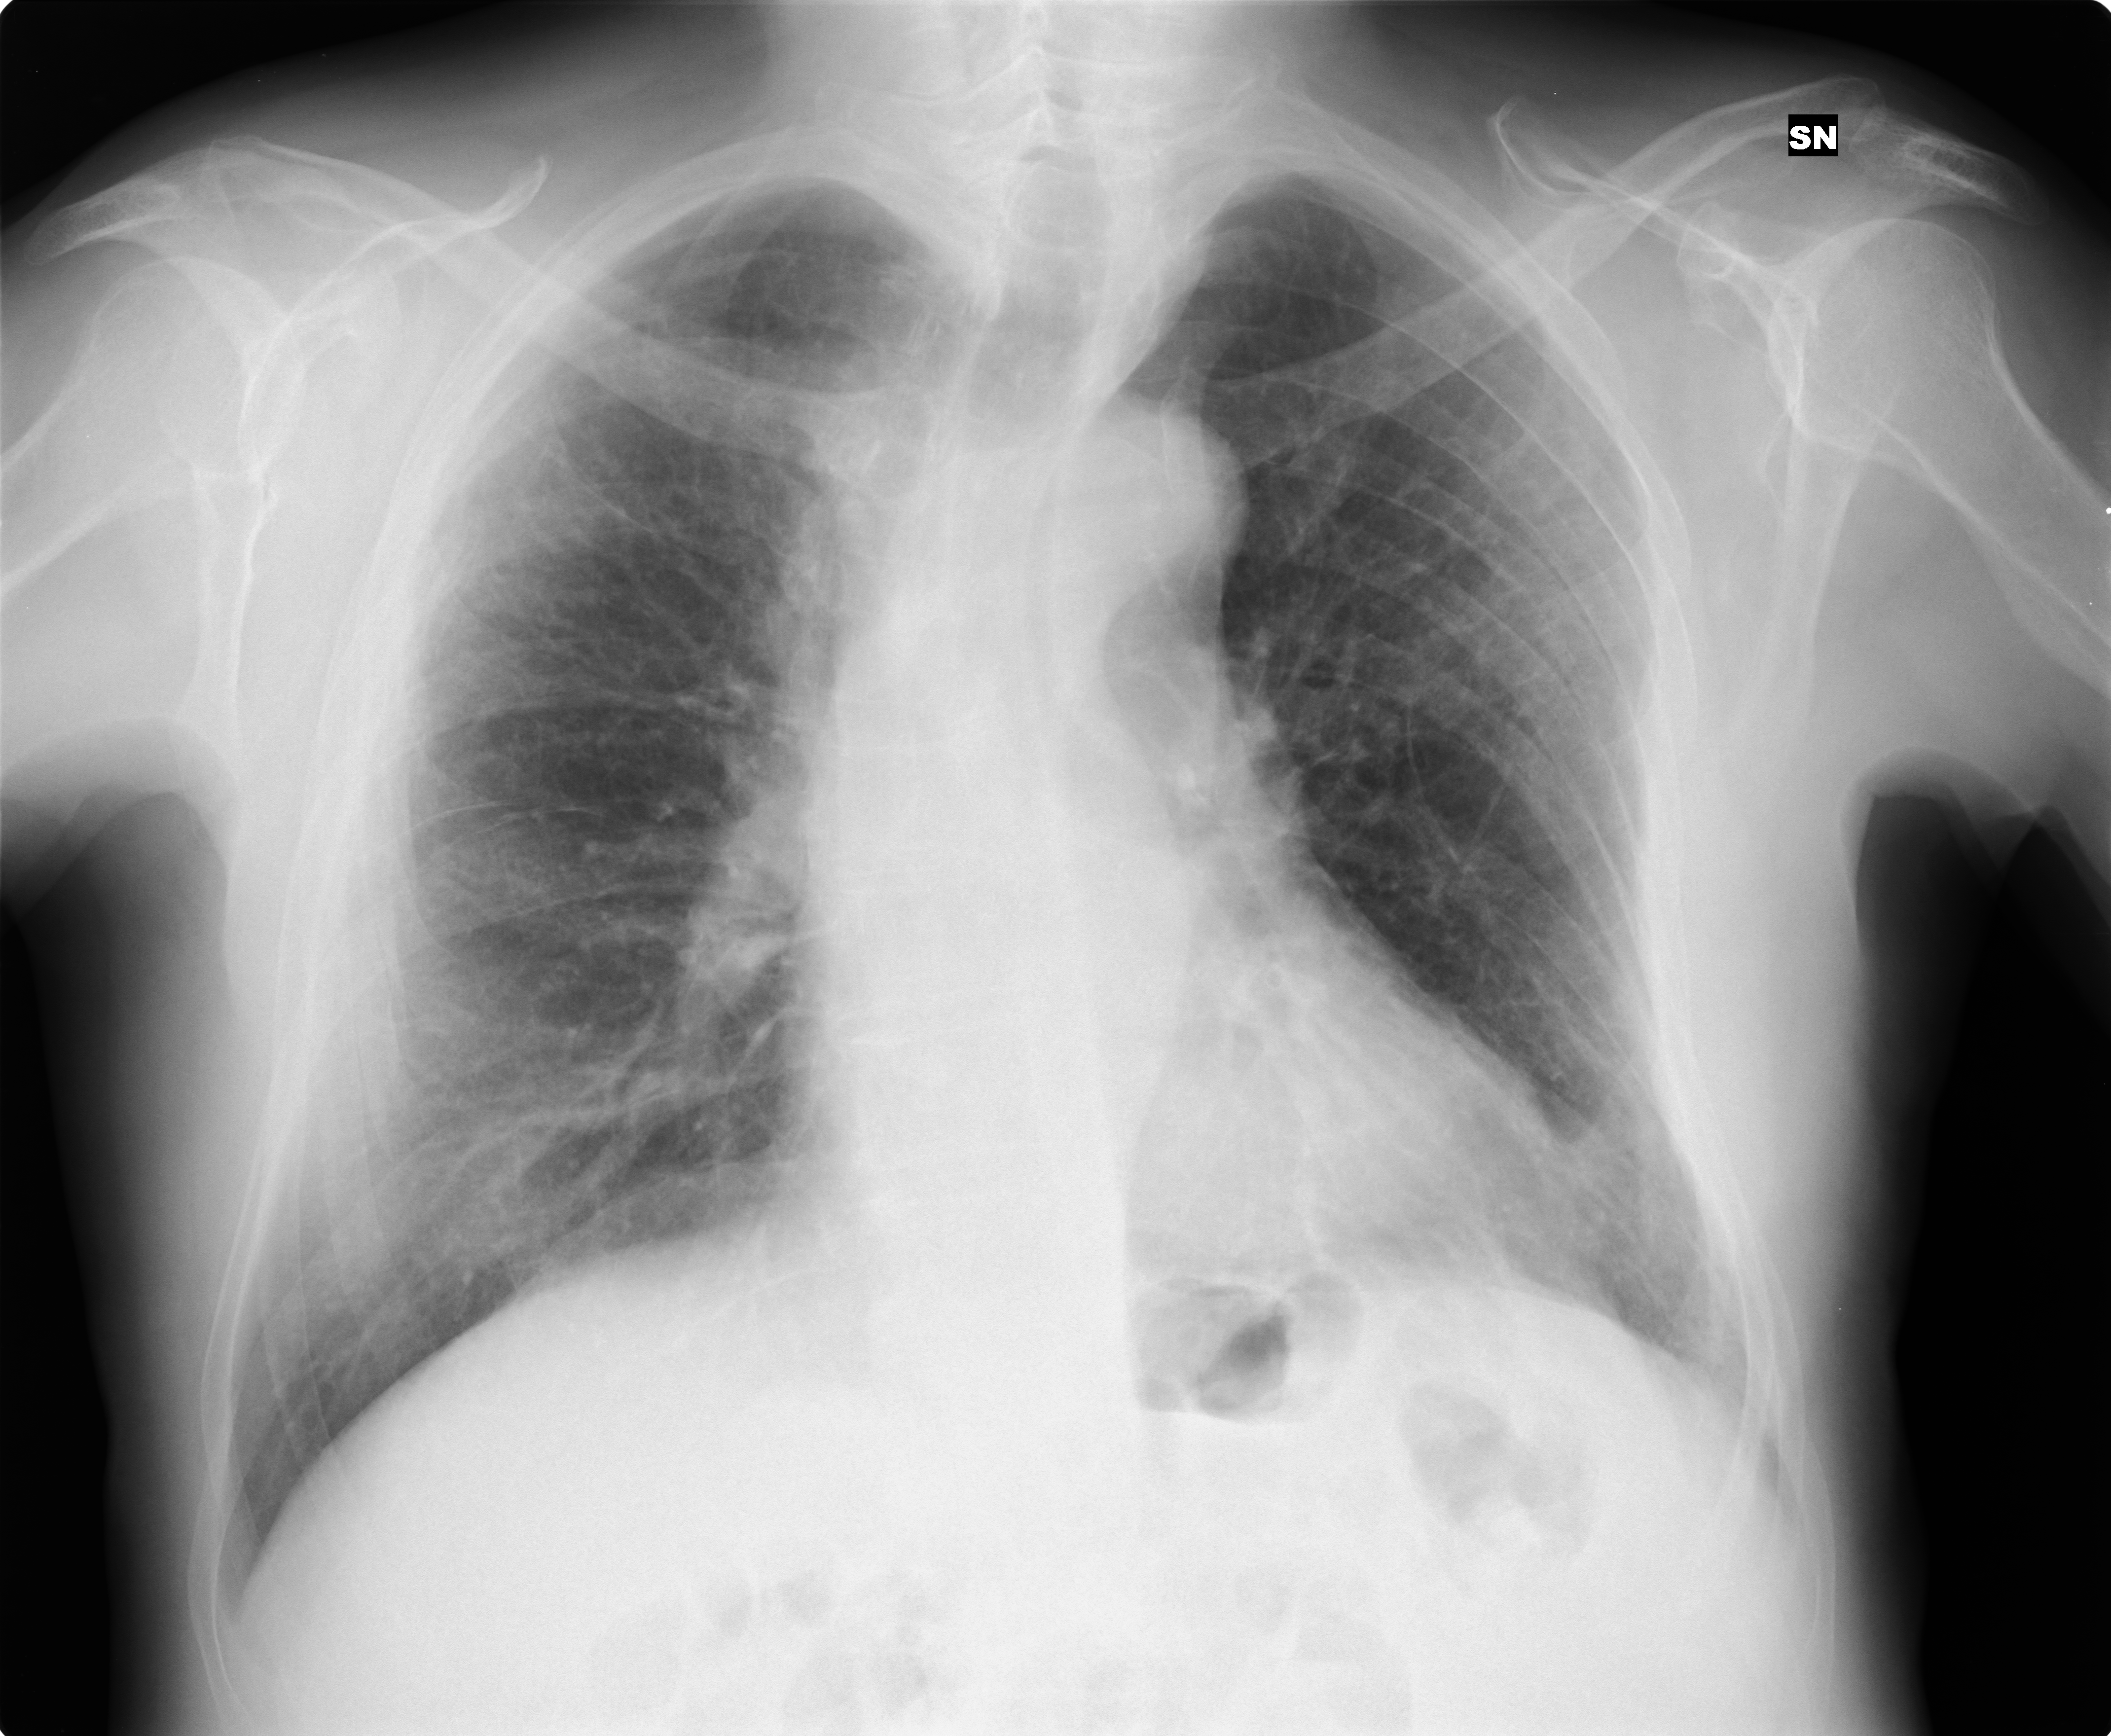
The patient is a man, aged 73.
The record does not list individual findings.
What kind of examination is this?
This is a radiograph of the chest.
A nasopharyngeal swab confirmed SARS-CoV-2 infection in this patient.
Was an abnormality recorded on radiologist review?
Yes. The examination was labelled abnormal by radiologists.